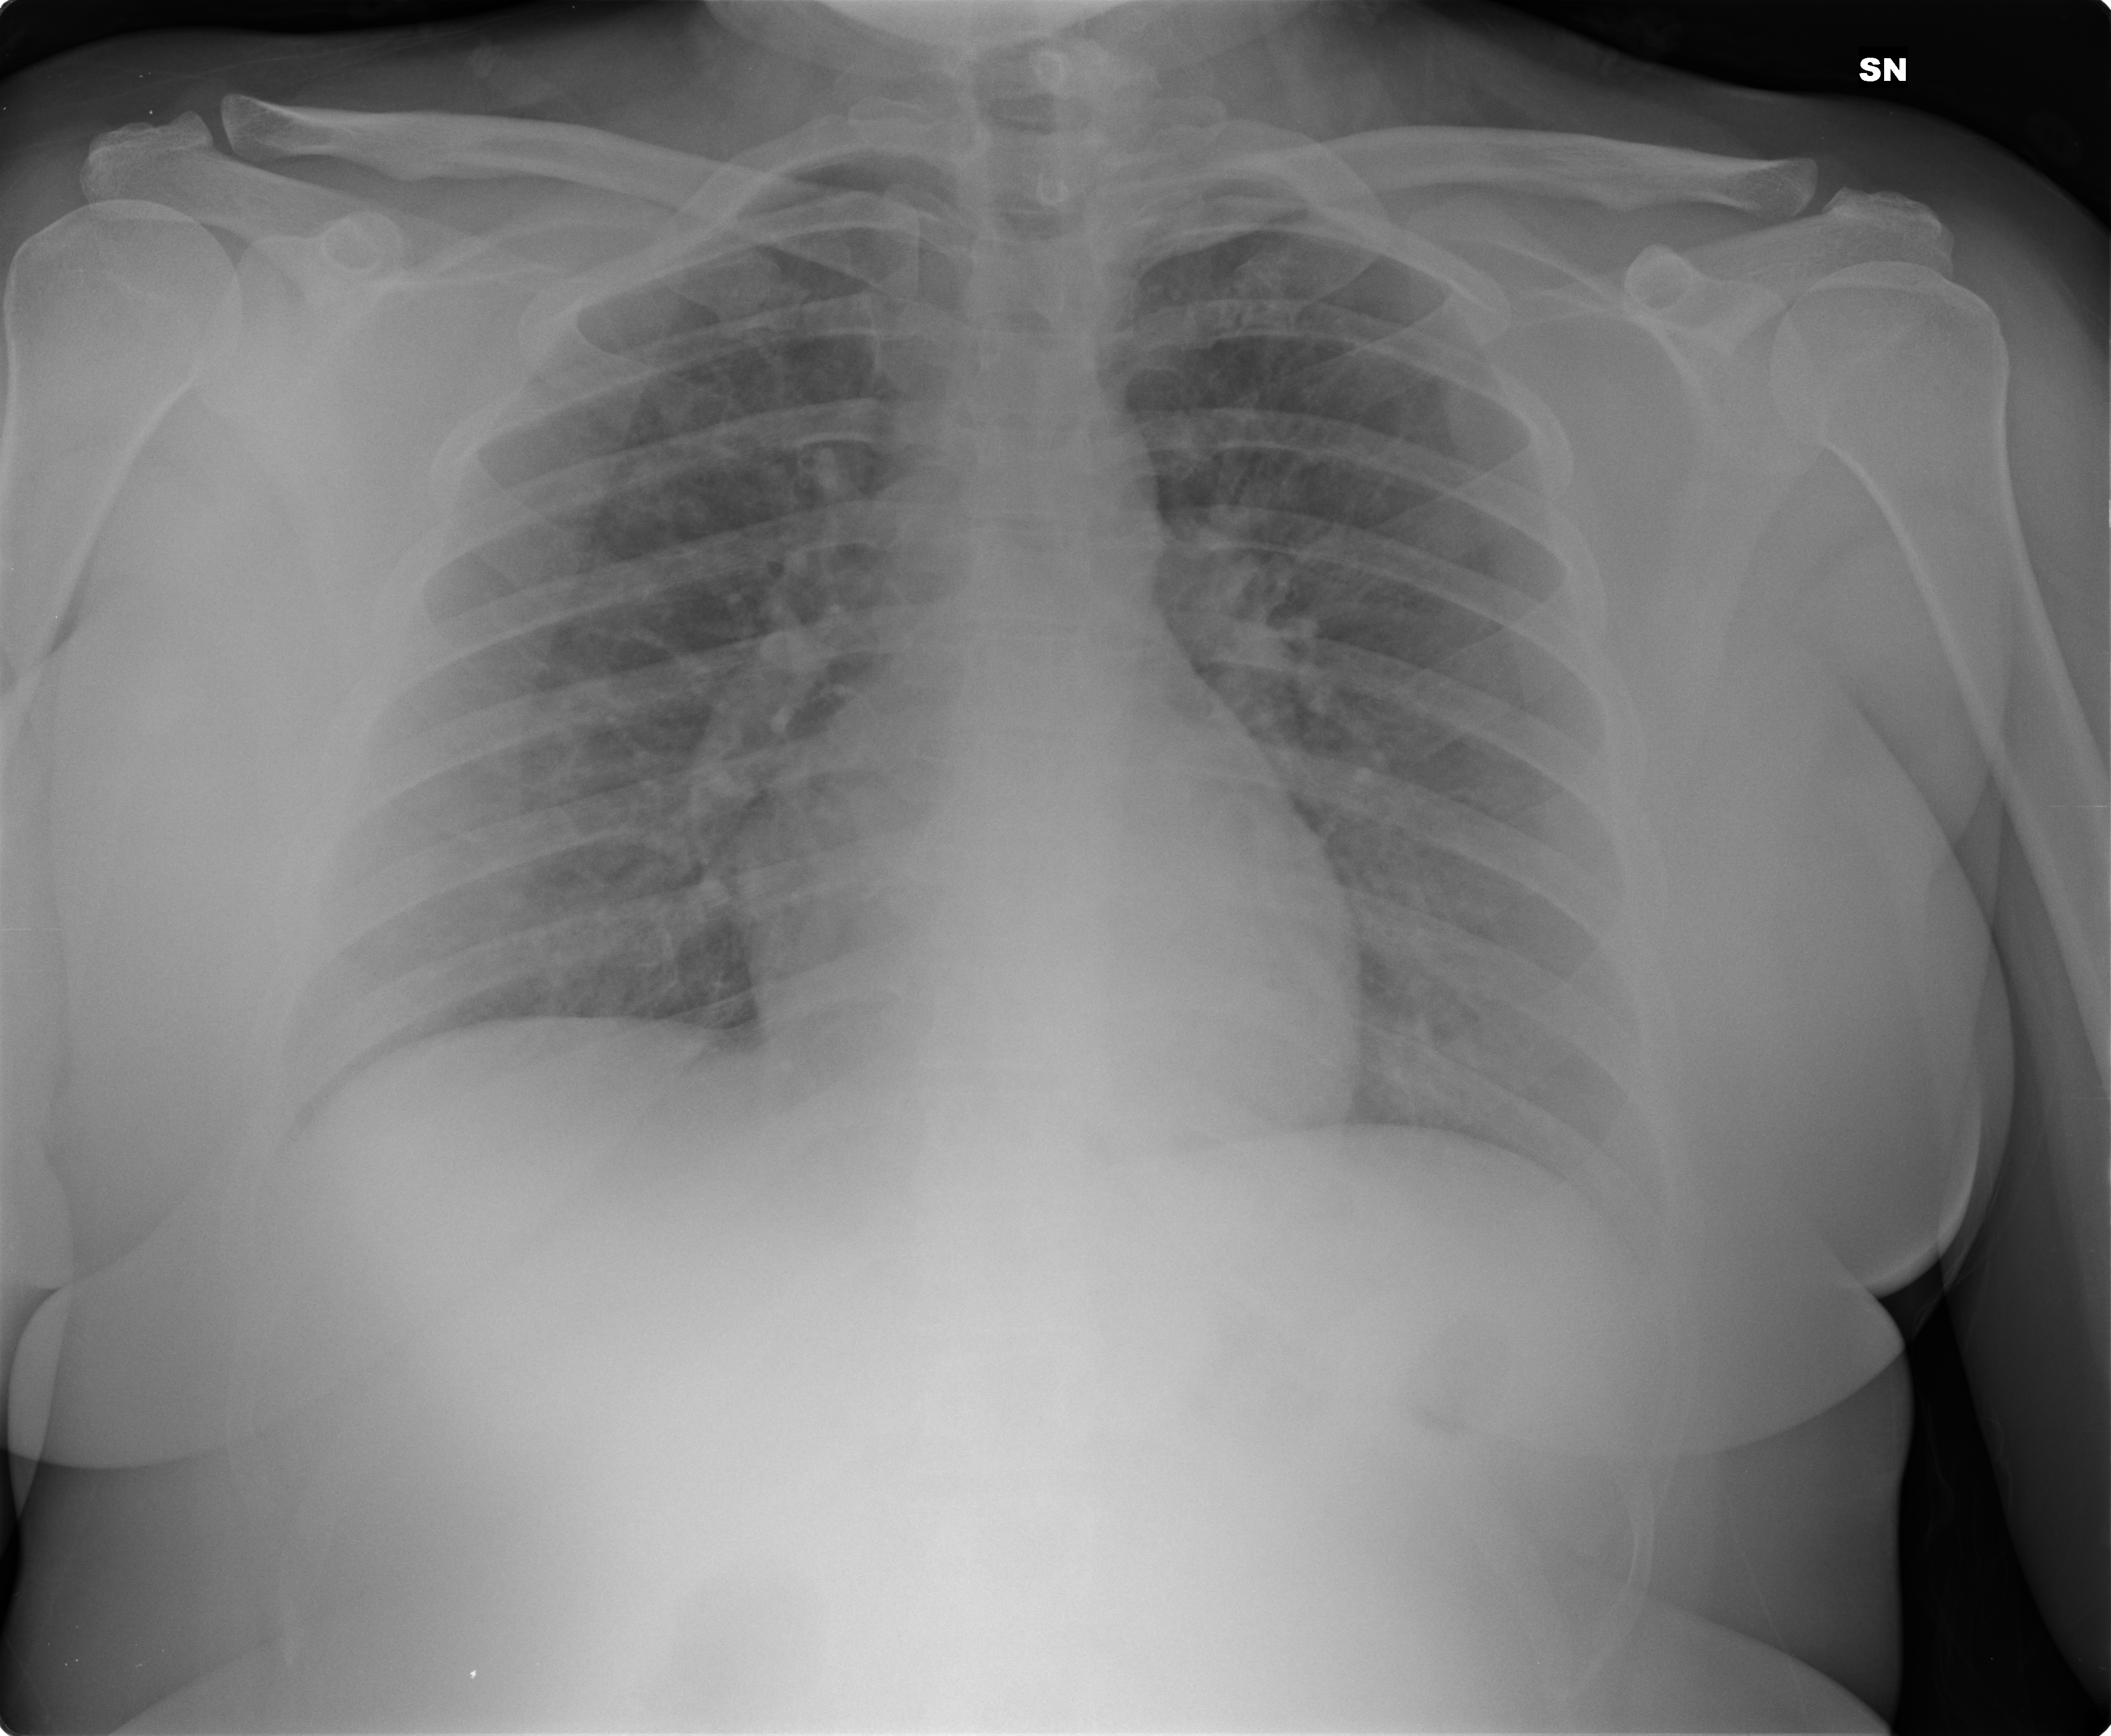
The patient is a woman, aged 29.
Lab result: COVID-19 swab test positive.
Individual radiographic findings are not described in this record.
Chest X-ray.
Radiologists classed the examination as showing a radiological finding.